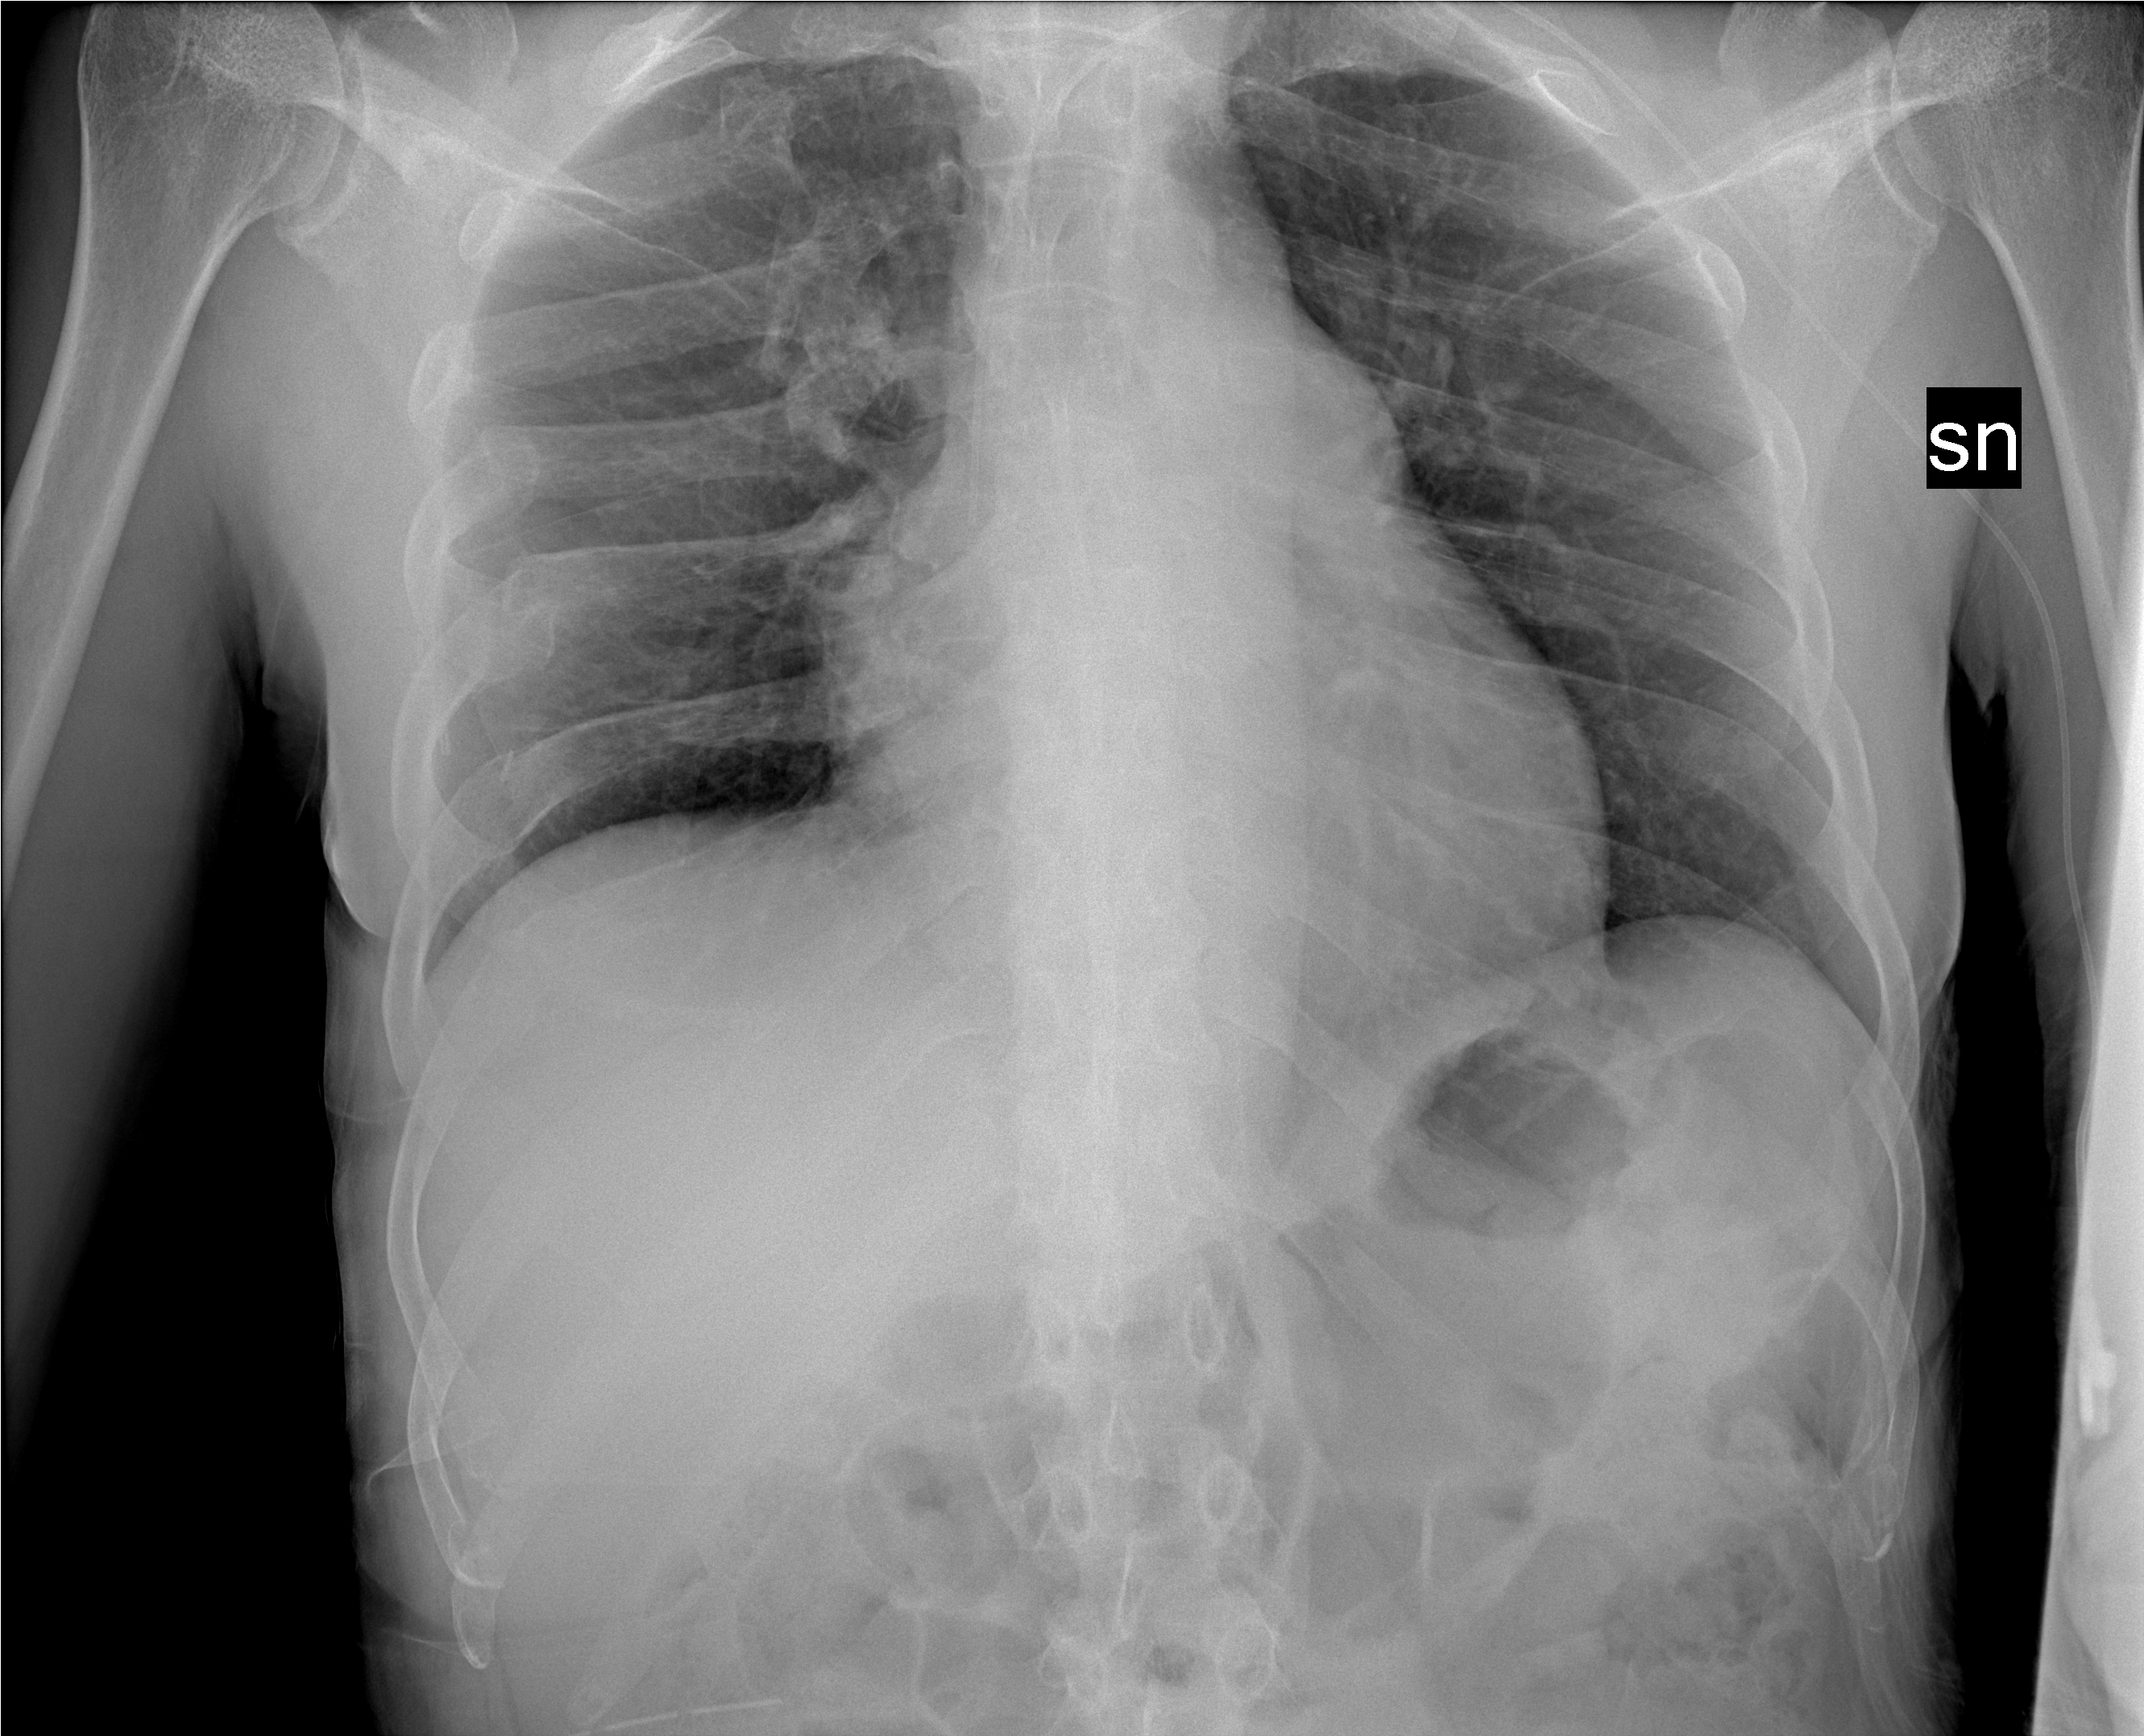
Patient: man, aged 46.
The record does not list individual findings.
Plain film of the chest, anteroposterior (AP) view.
Radiologists recorded no apparent lung abnormality.
The patient tested positive for COVID-19 on a nasopharyngeal swab.